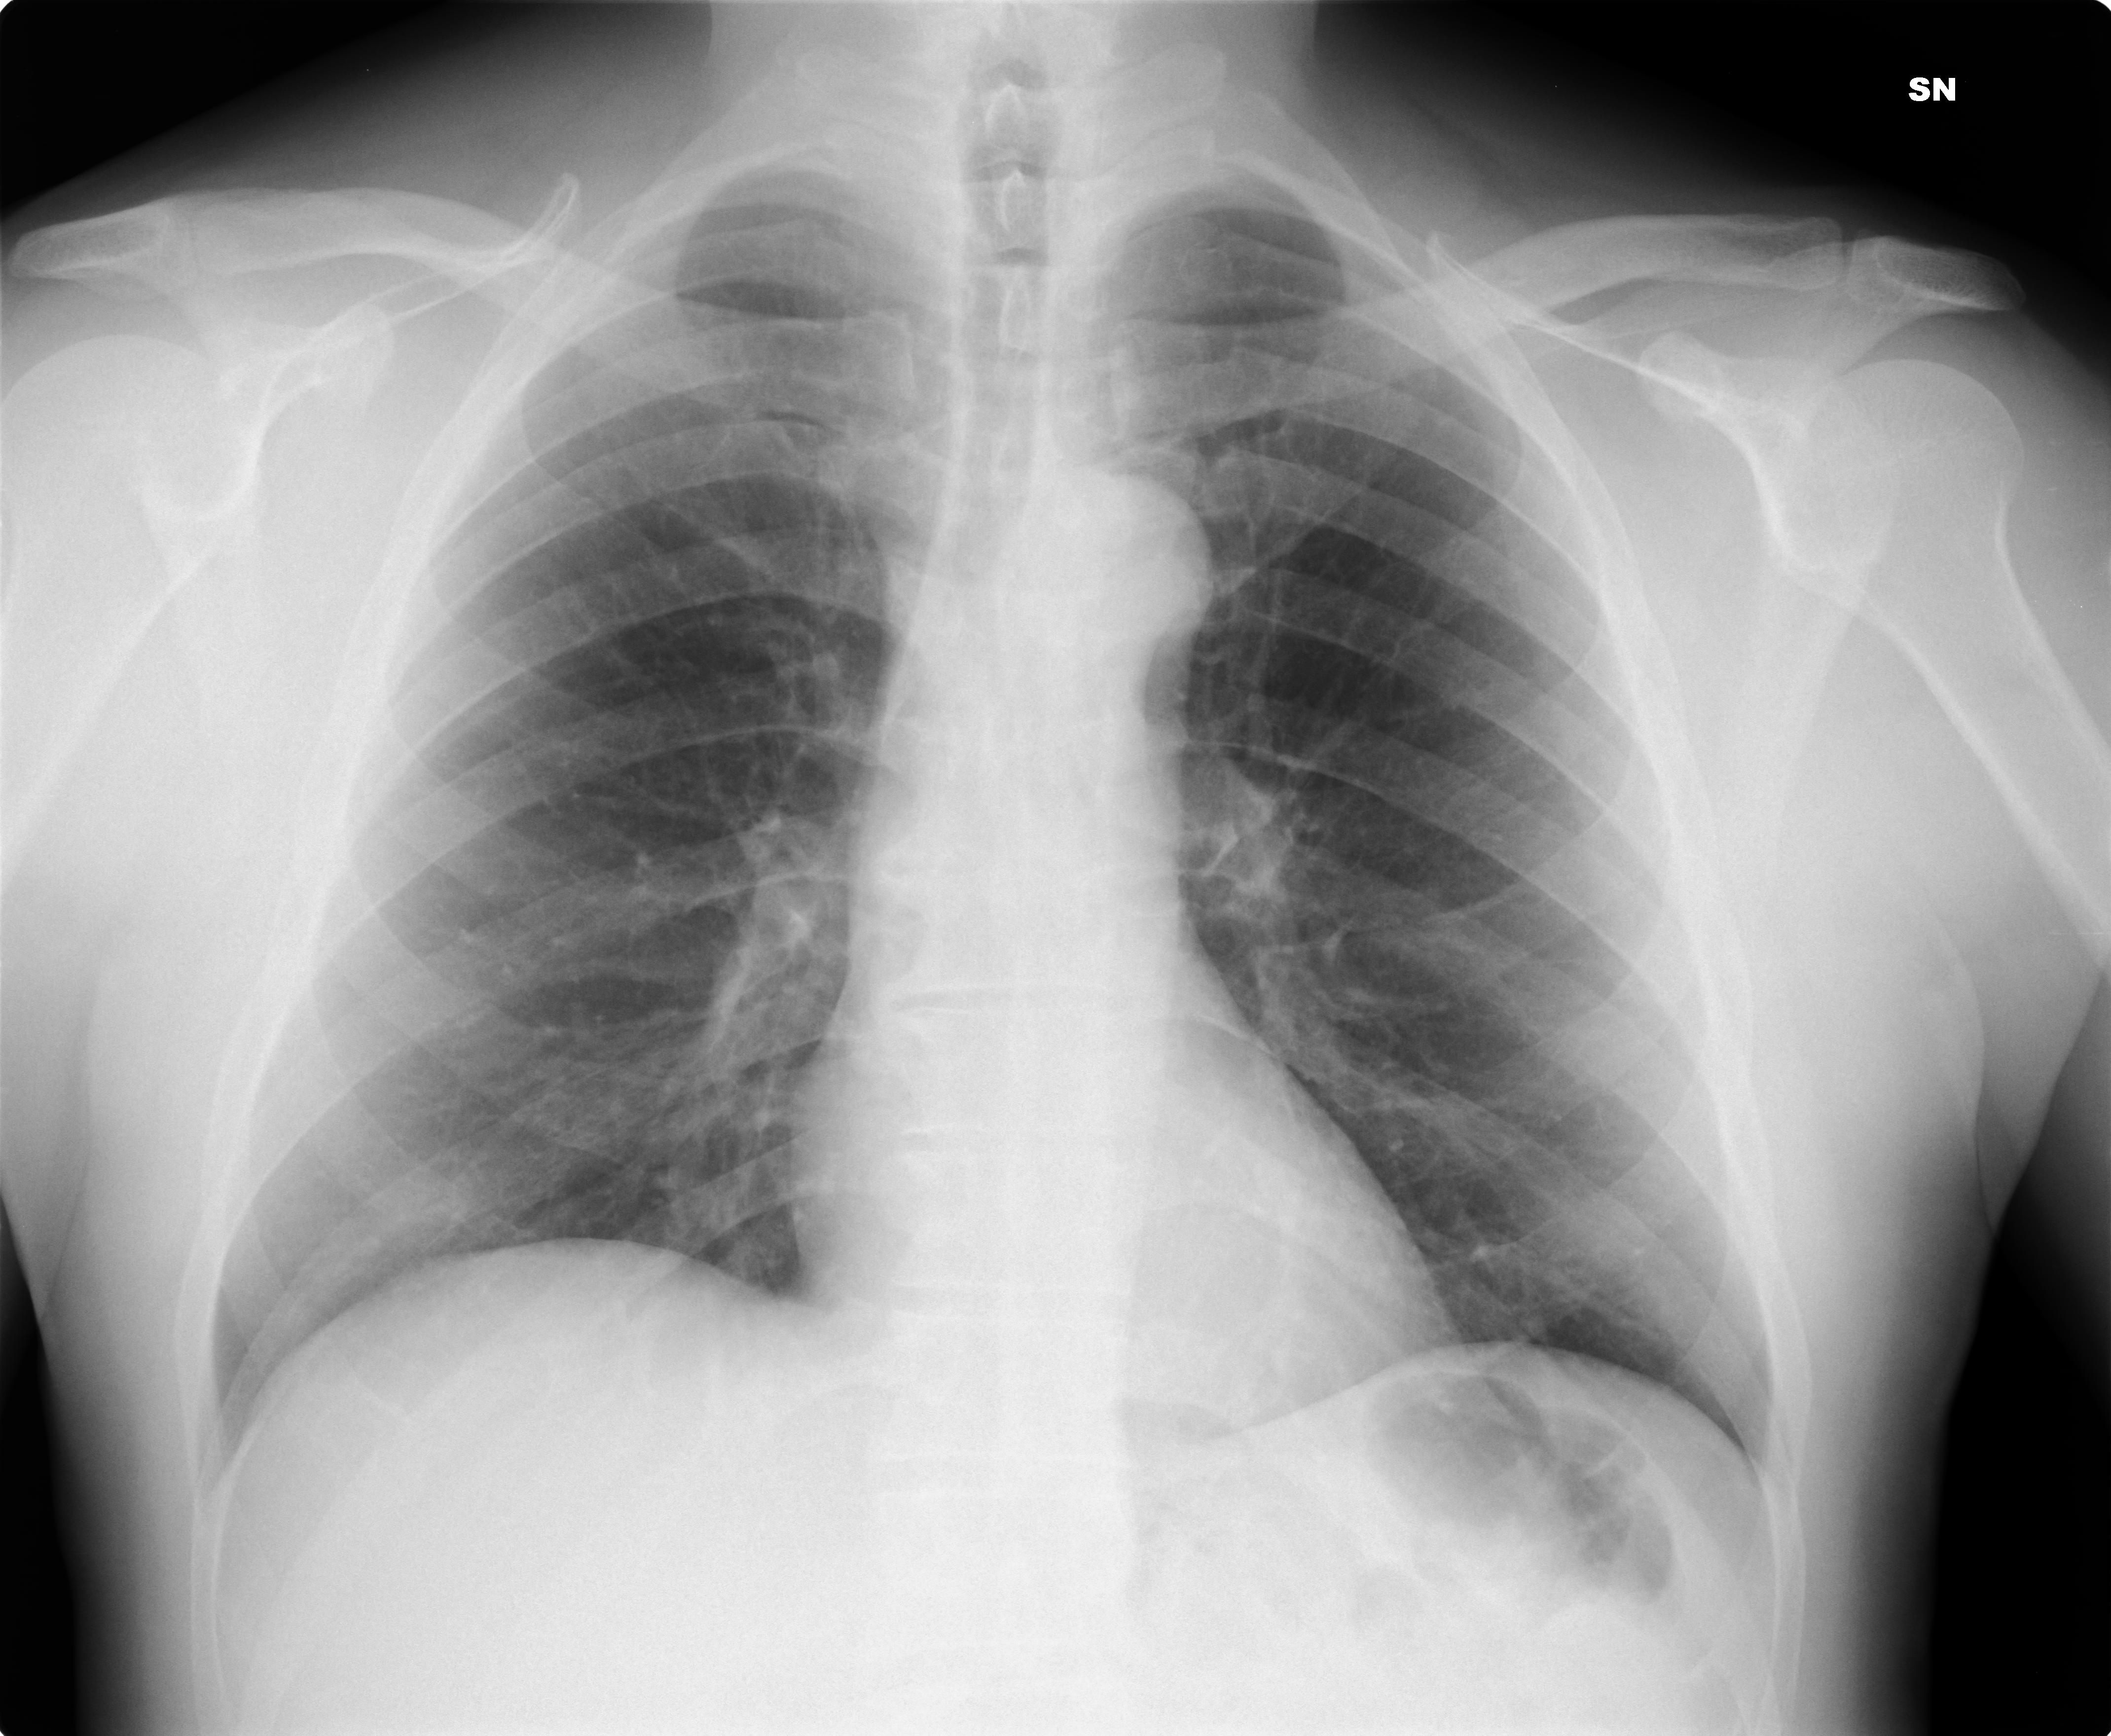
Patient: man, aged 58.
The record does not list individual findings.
Chest X-ray (CXR).
Review by radiologists found no apparent lung pathology.
The patient tested negative for COVID-19 on a nasopharyngeal swab.